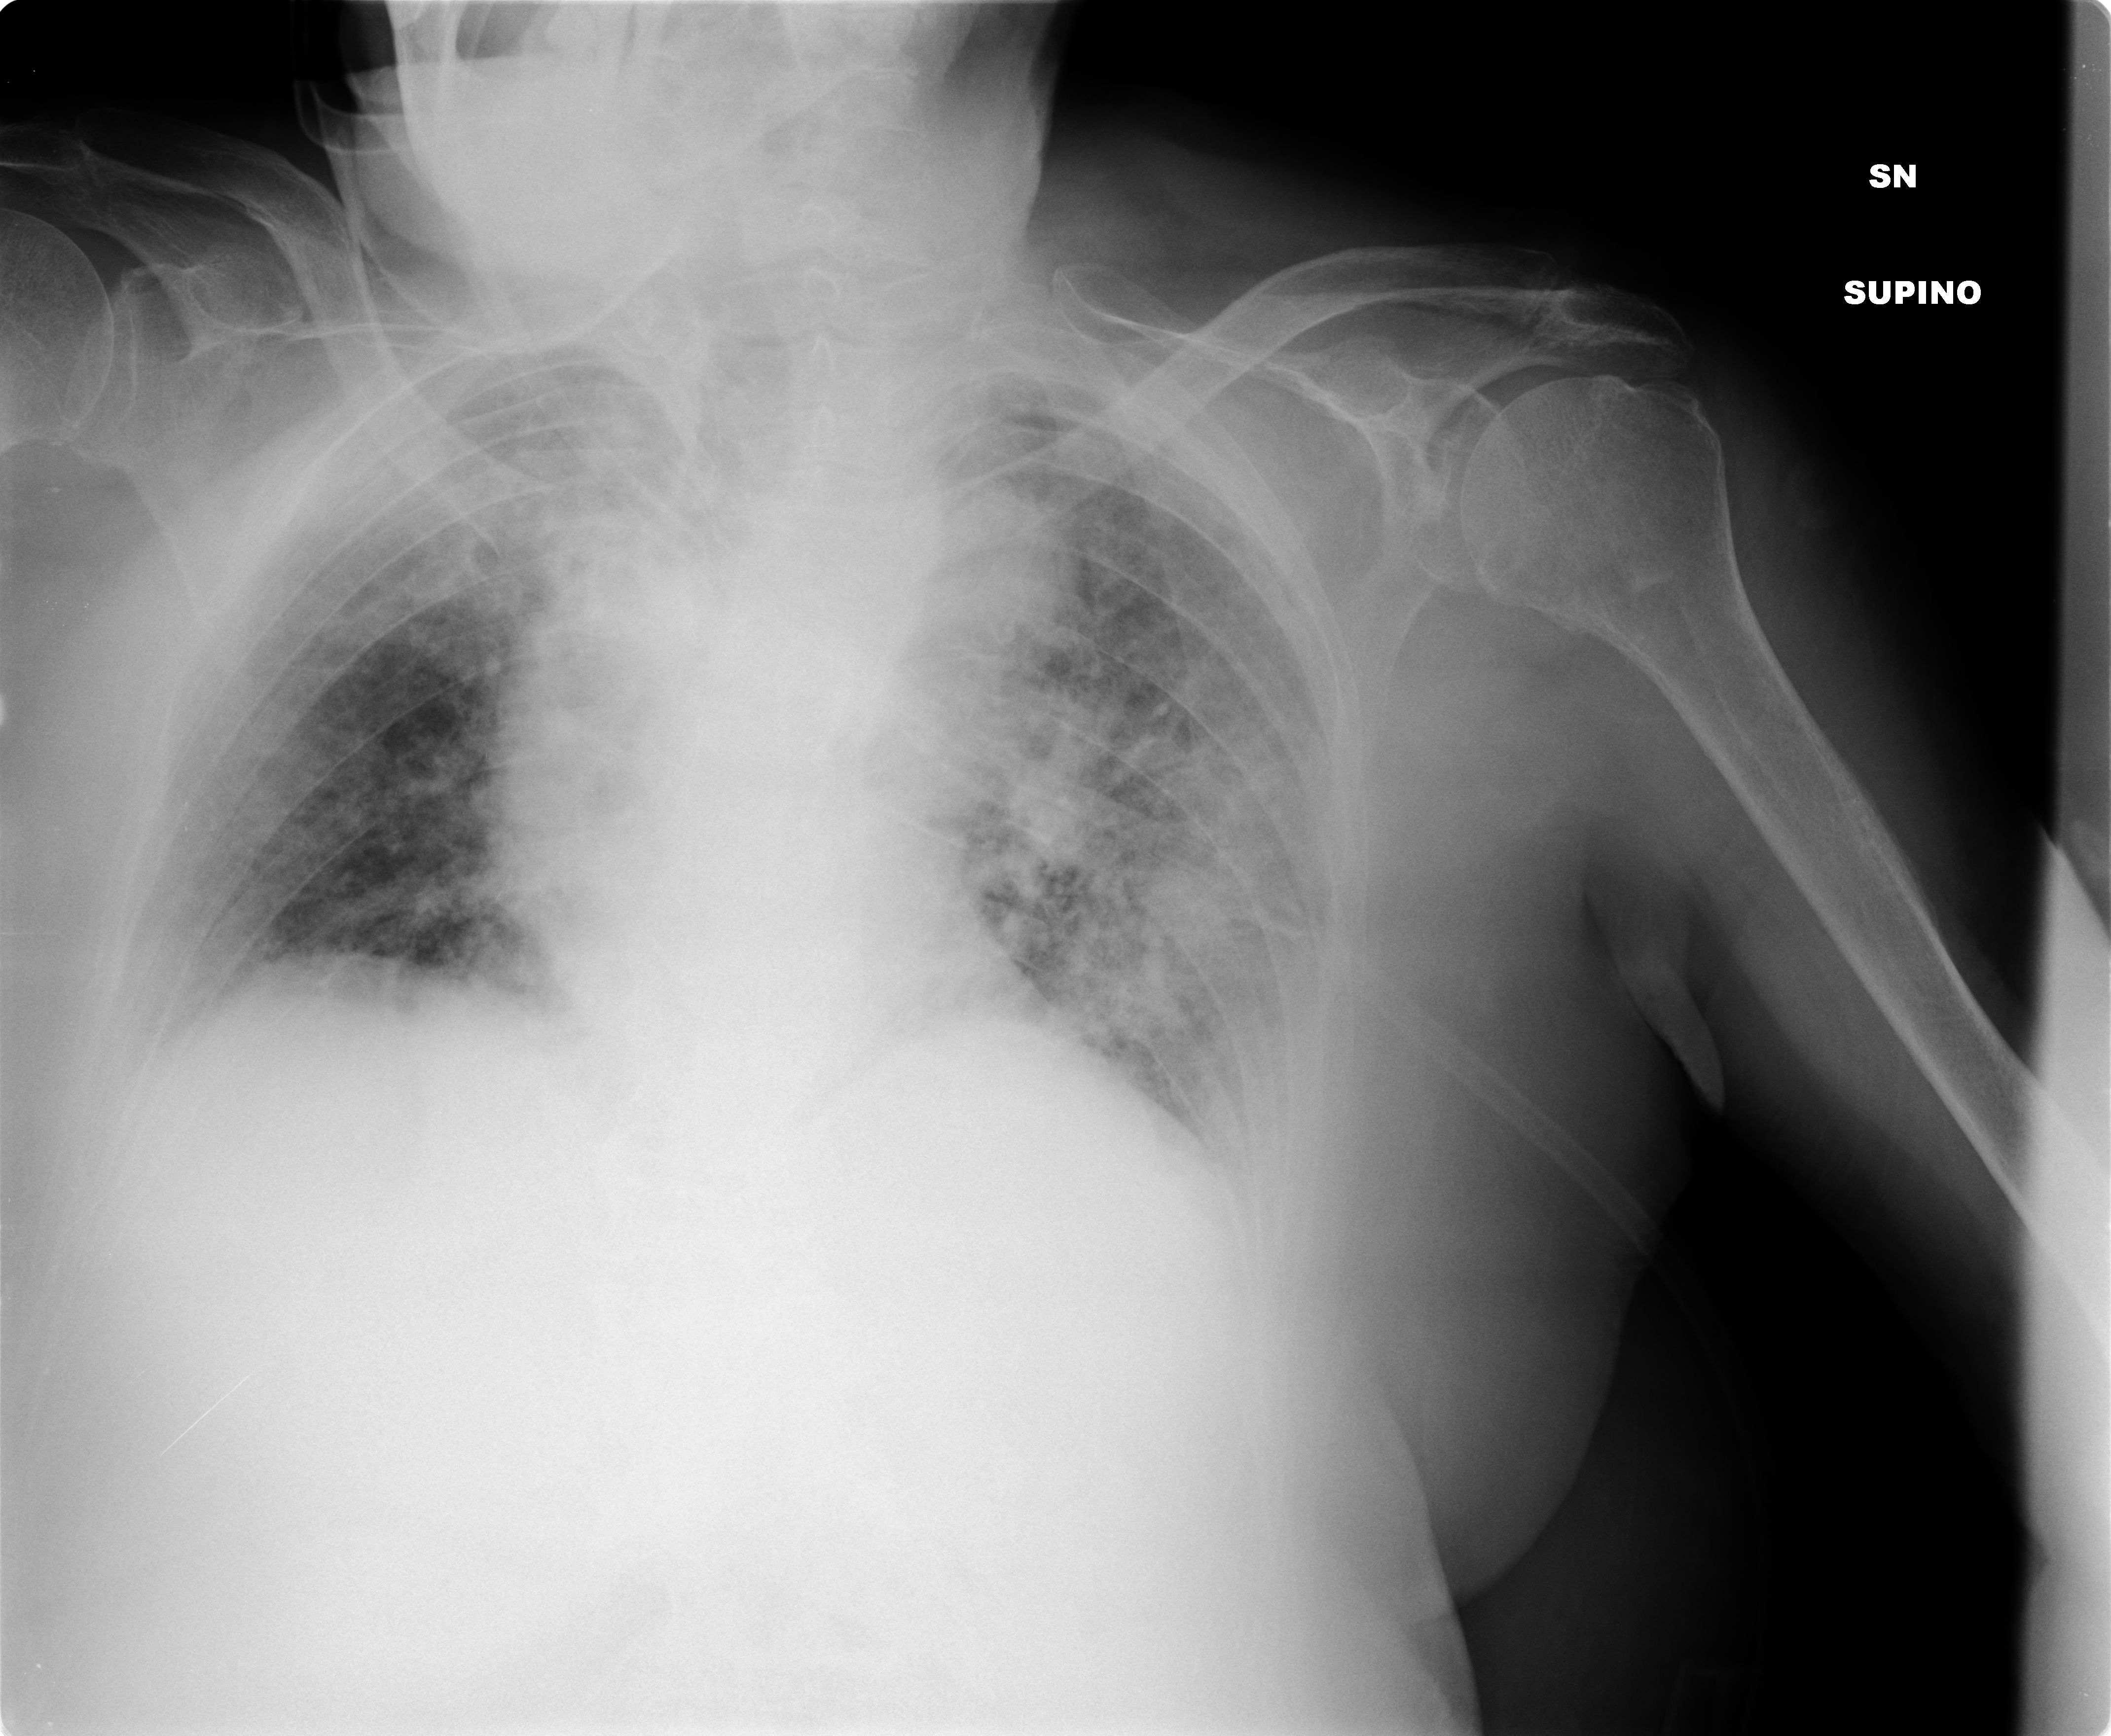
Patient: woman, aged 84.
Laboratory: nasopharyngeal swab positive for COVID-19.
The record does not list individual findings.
Radiograph of the thorax.
Radiologists recorded an abnormal finding.